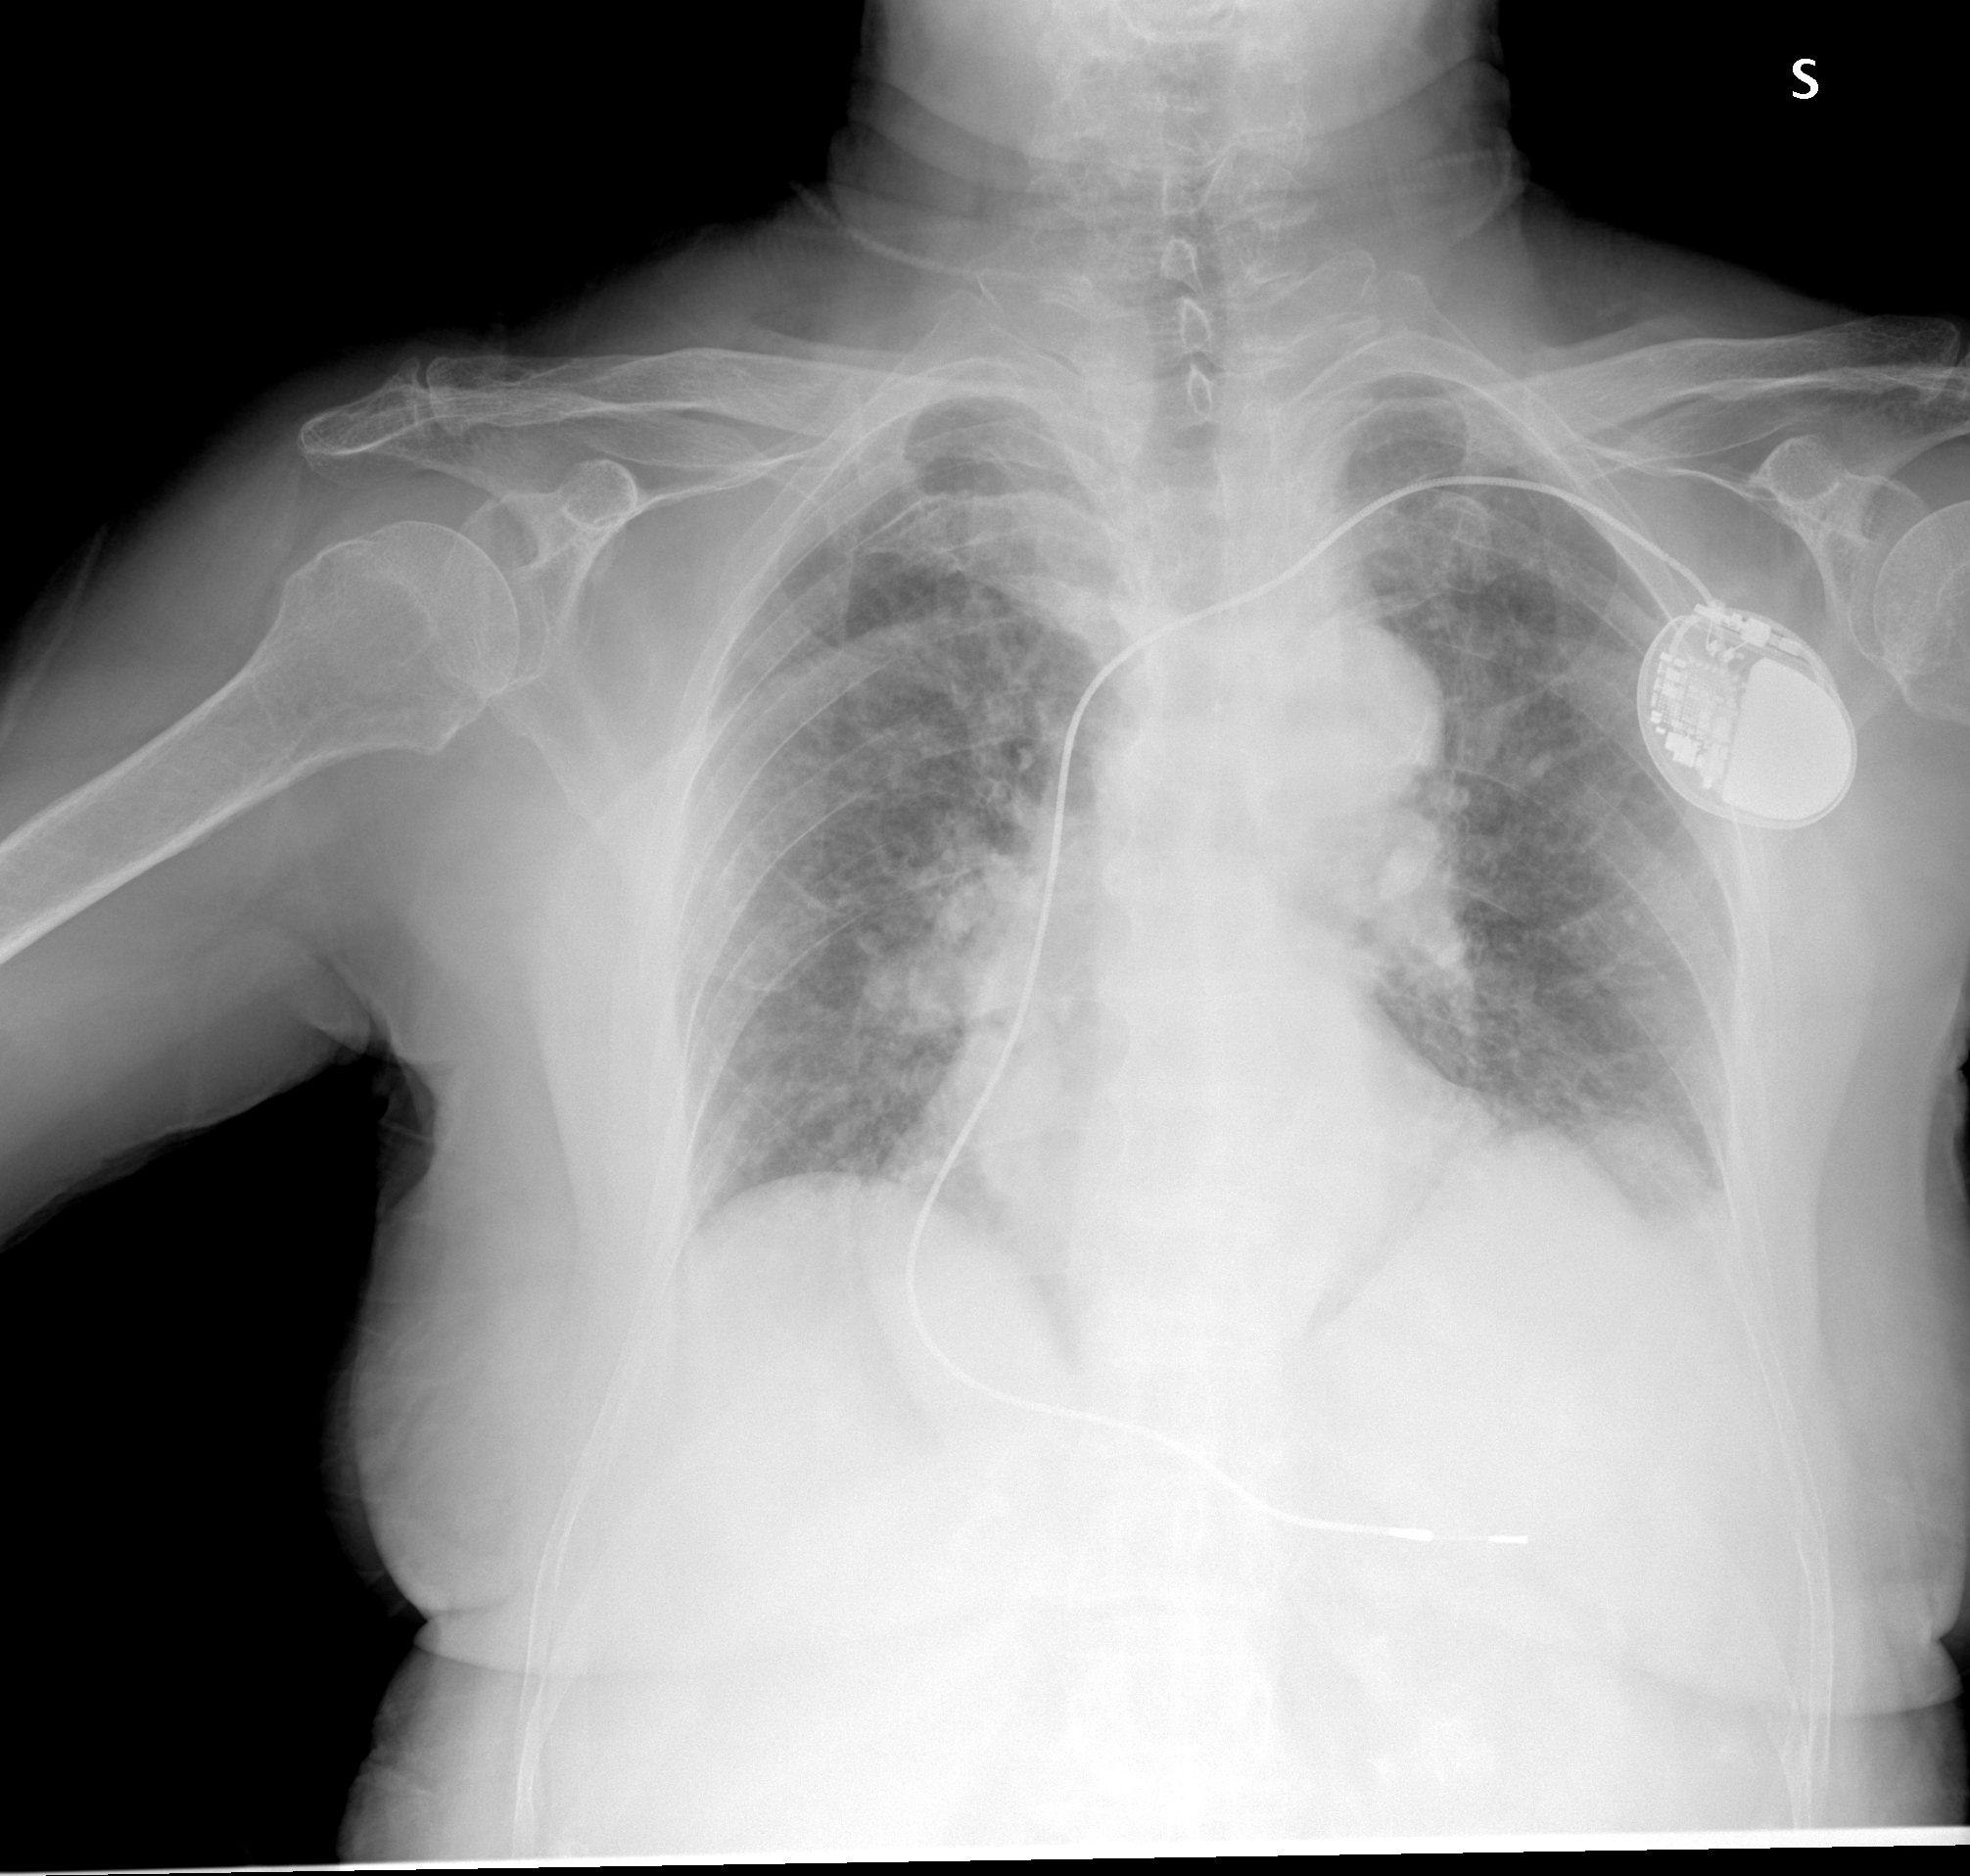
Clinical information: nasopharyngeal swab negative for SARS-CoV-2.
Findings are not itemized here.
Plain film of the chest, AP view.
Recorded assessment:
Abnormal (finding recorded).